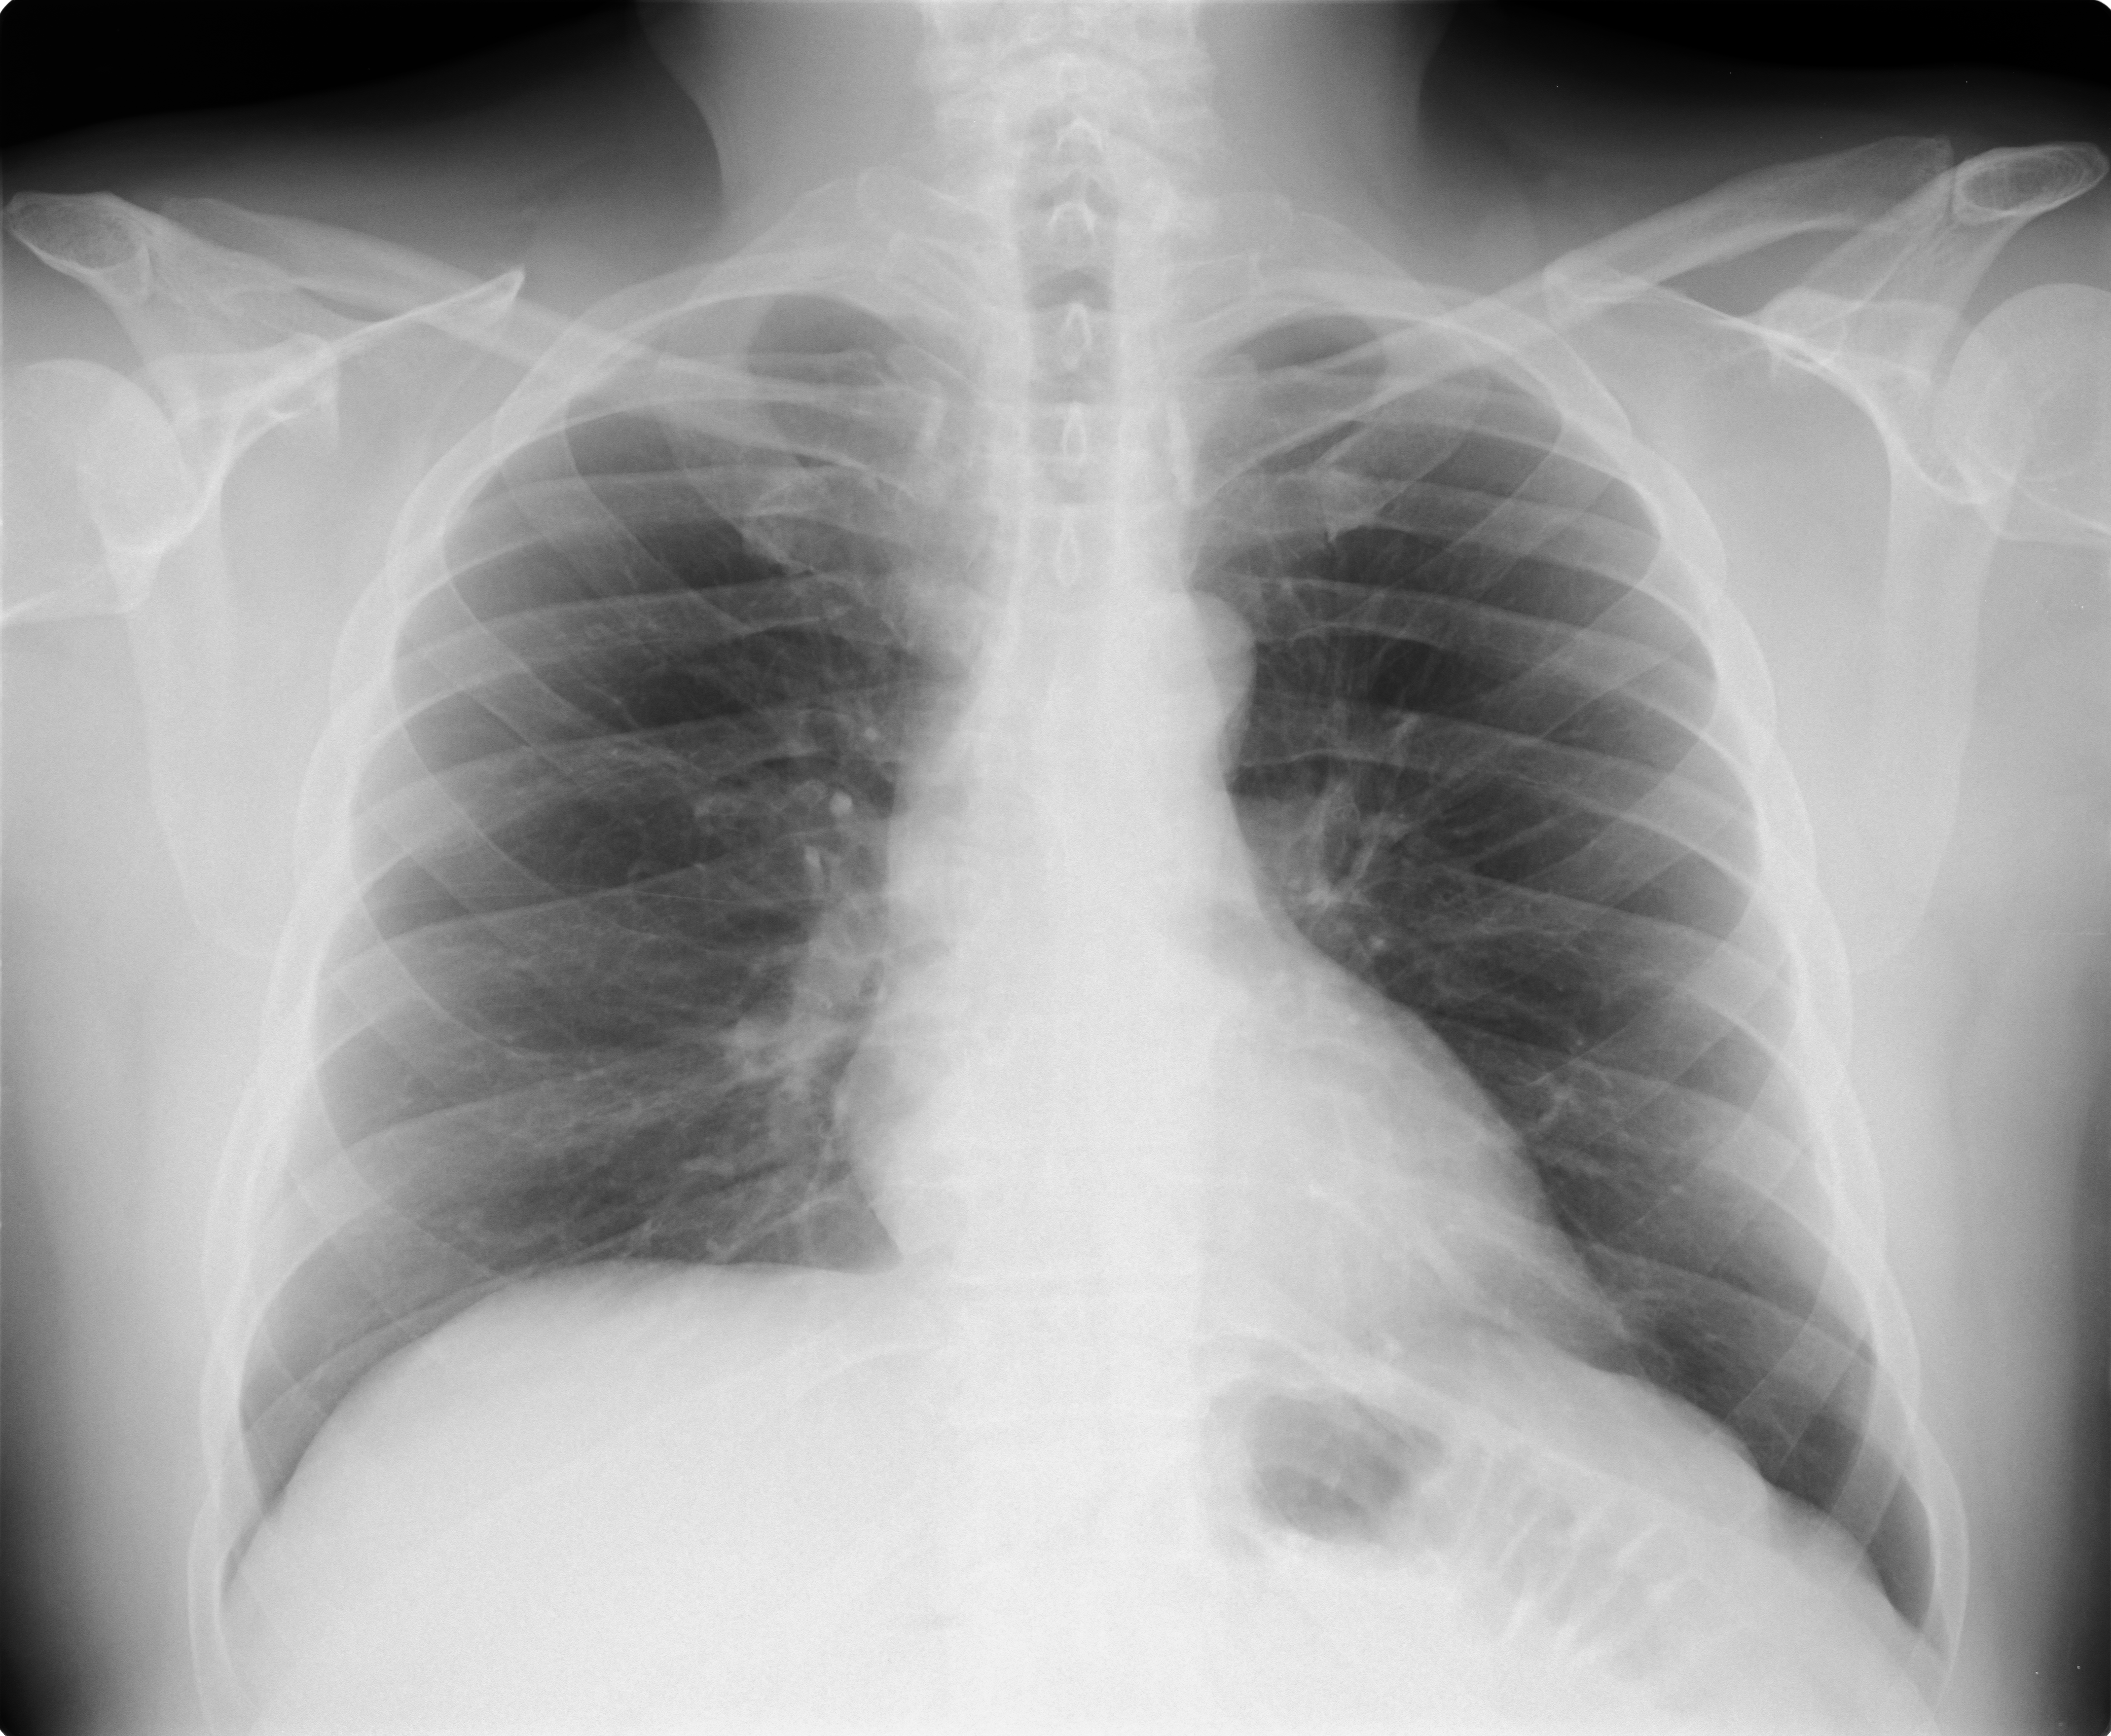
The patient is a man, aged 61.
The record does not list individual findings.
Chest X-ray (CXR).
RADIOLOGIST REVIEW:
No apparent lung abnormality.
LABORATORY (SARS-CoV-2, nasopharyngeal swab):
Negative (virus not detected).